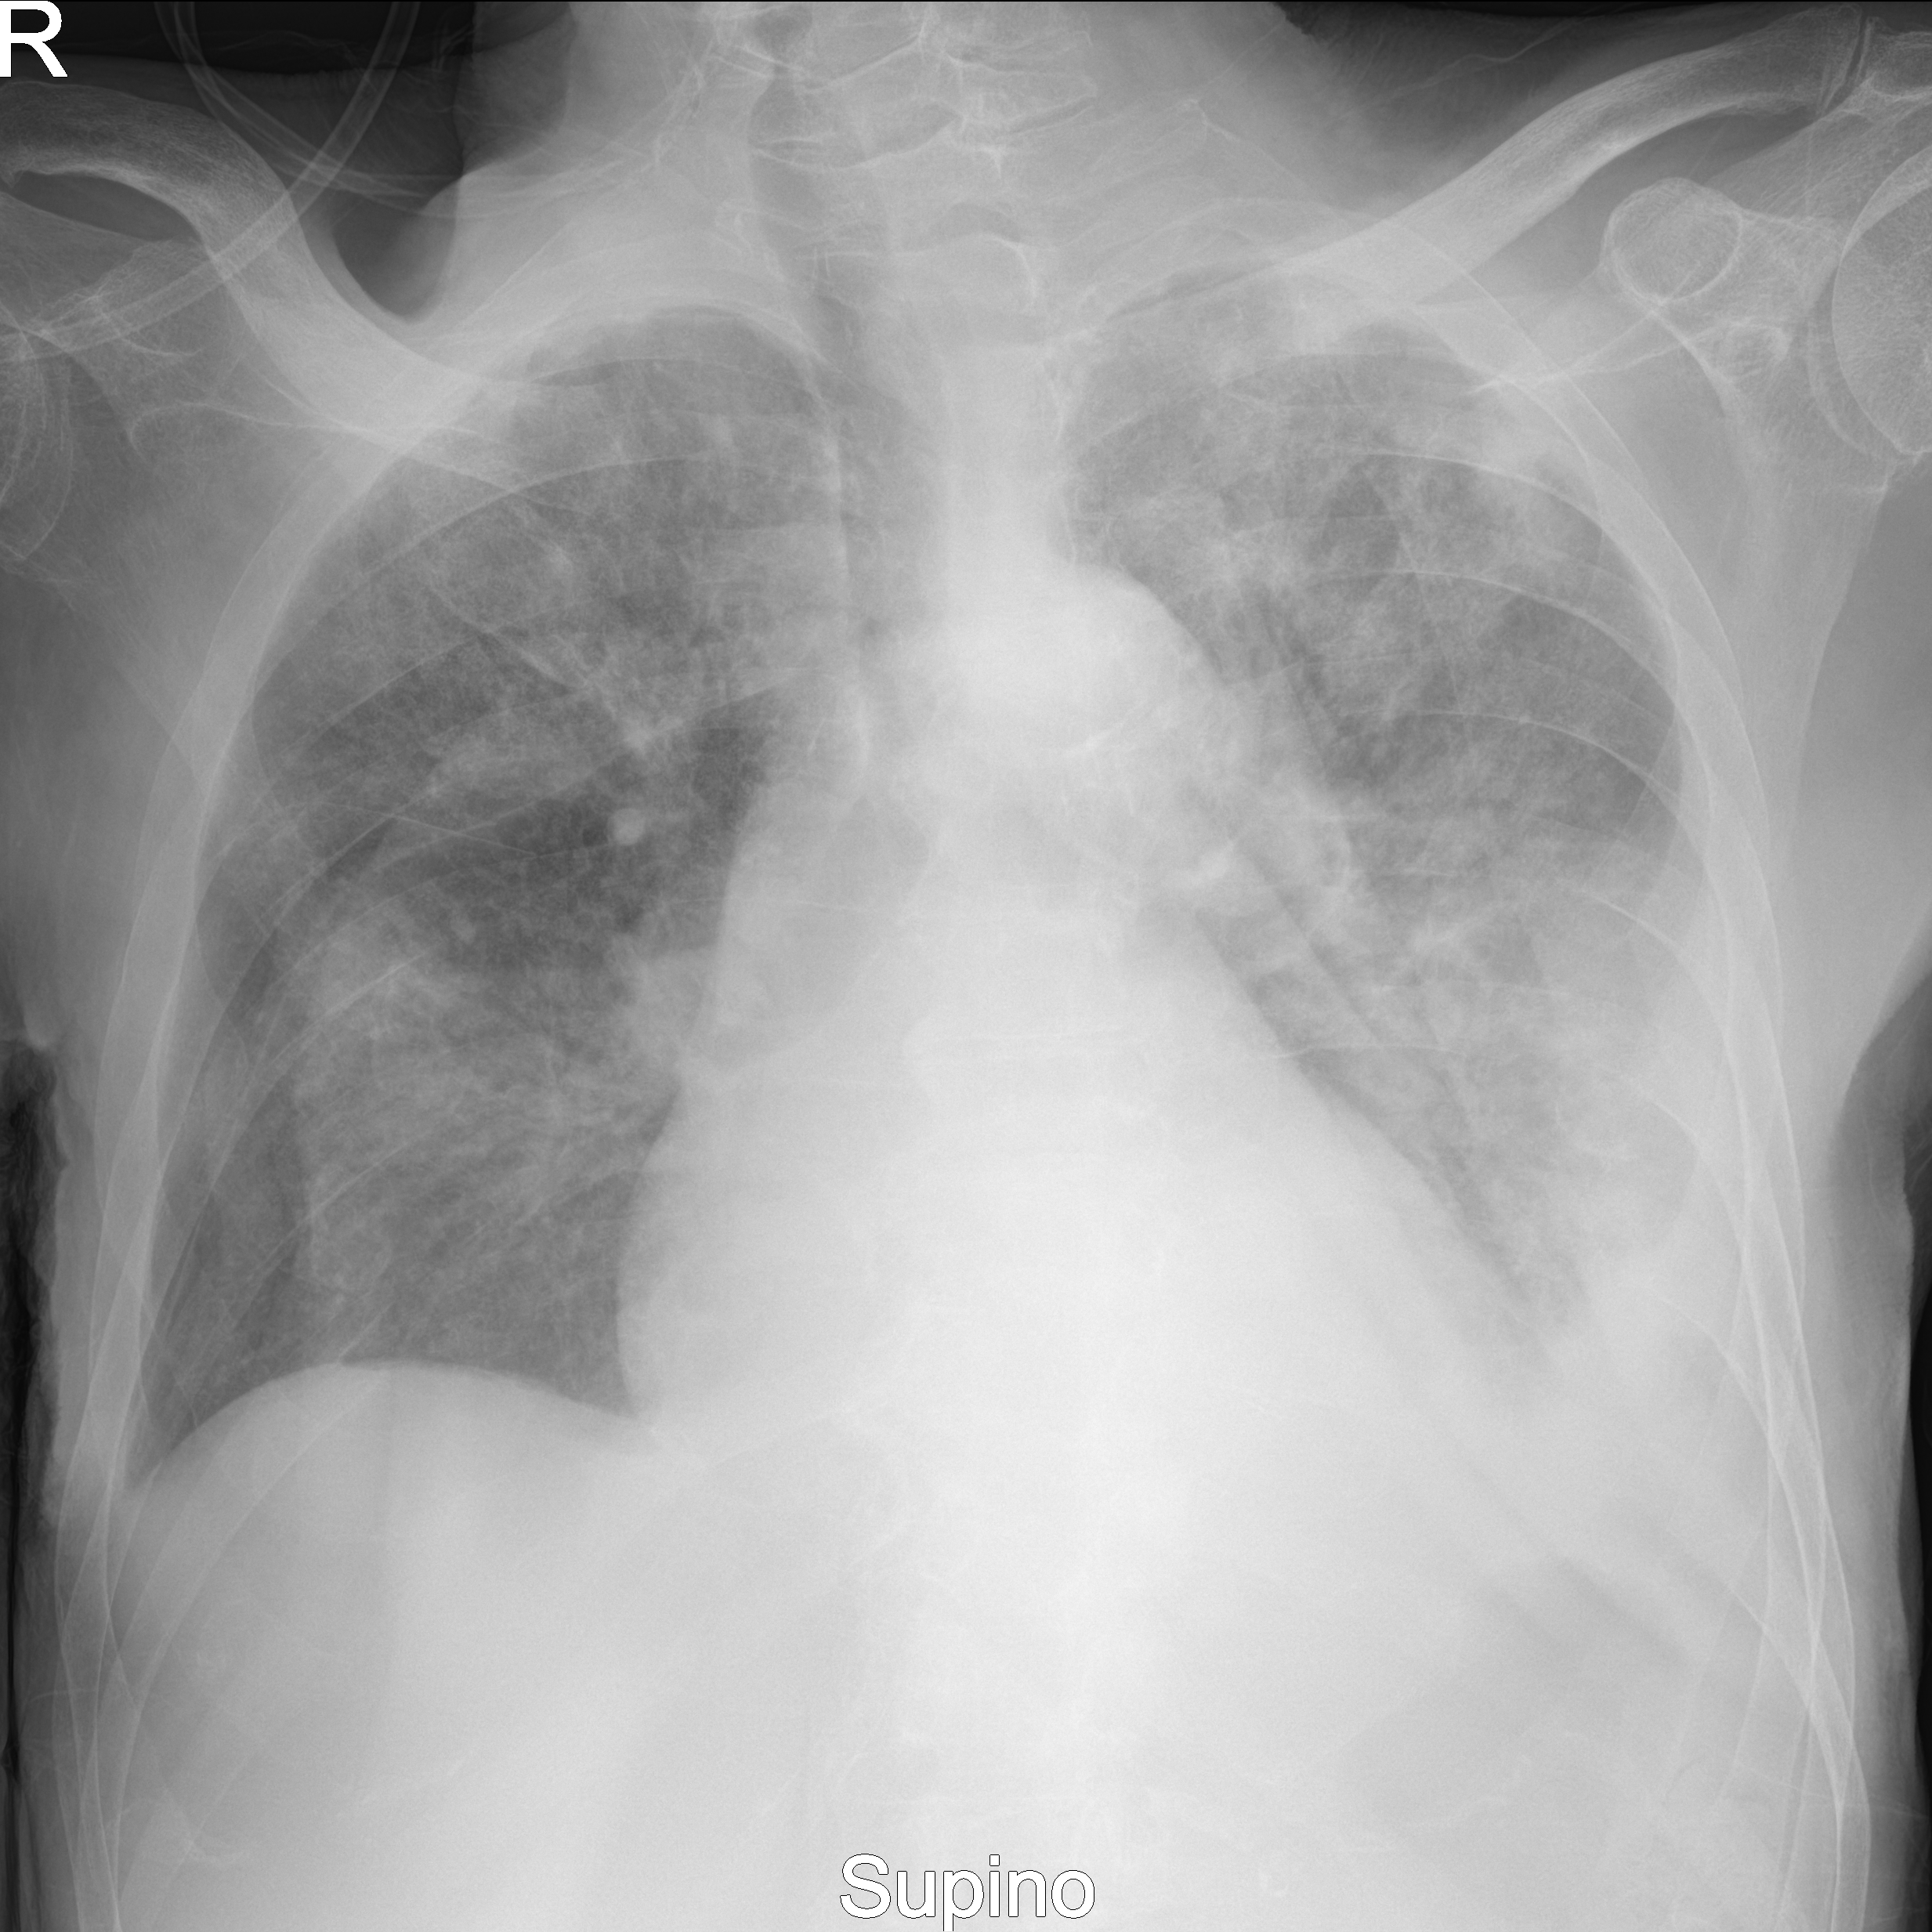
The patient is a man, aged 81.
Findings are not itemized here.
Examination: chest radiograph, single anteroposterior (AP) view.
LABORATORY (SARS-CoV-2, nasopharyngeal swab):
Positive (virus detected).